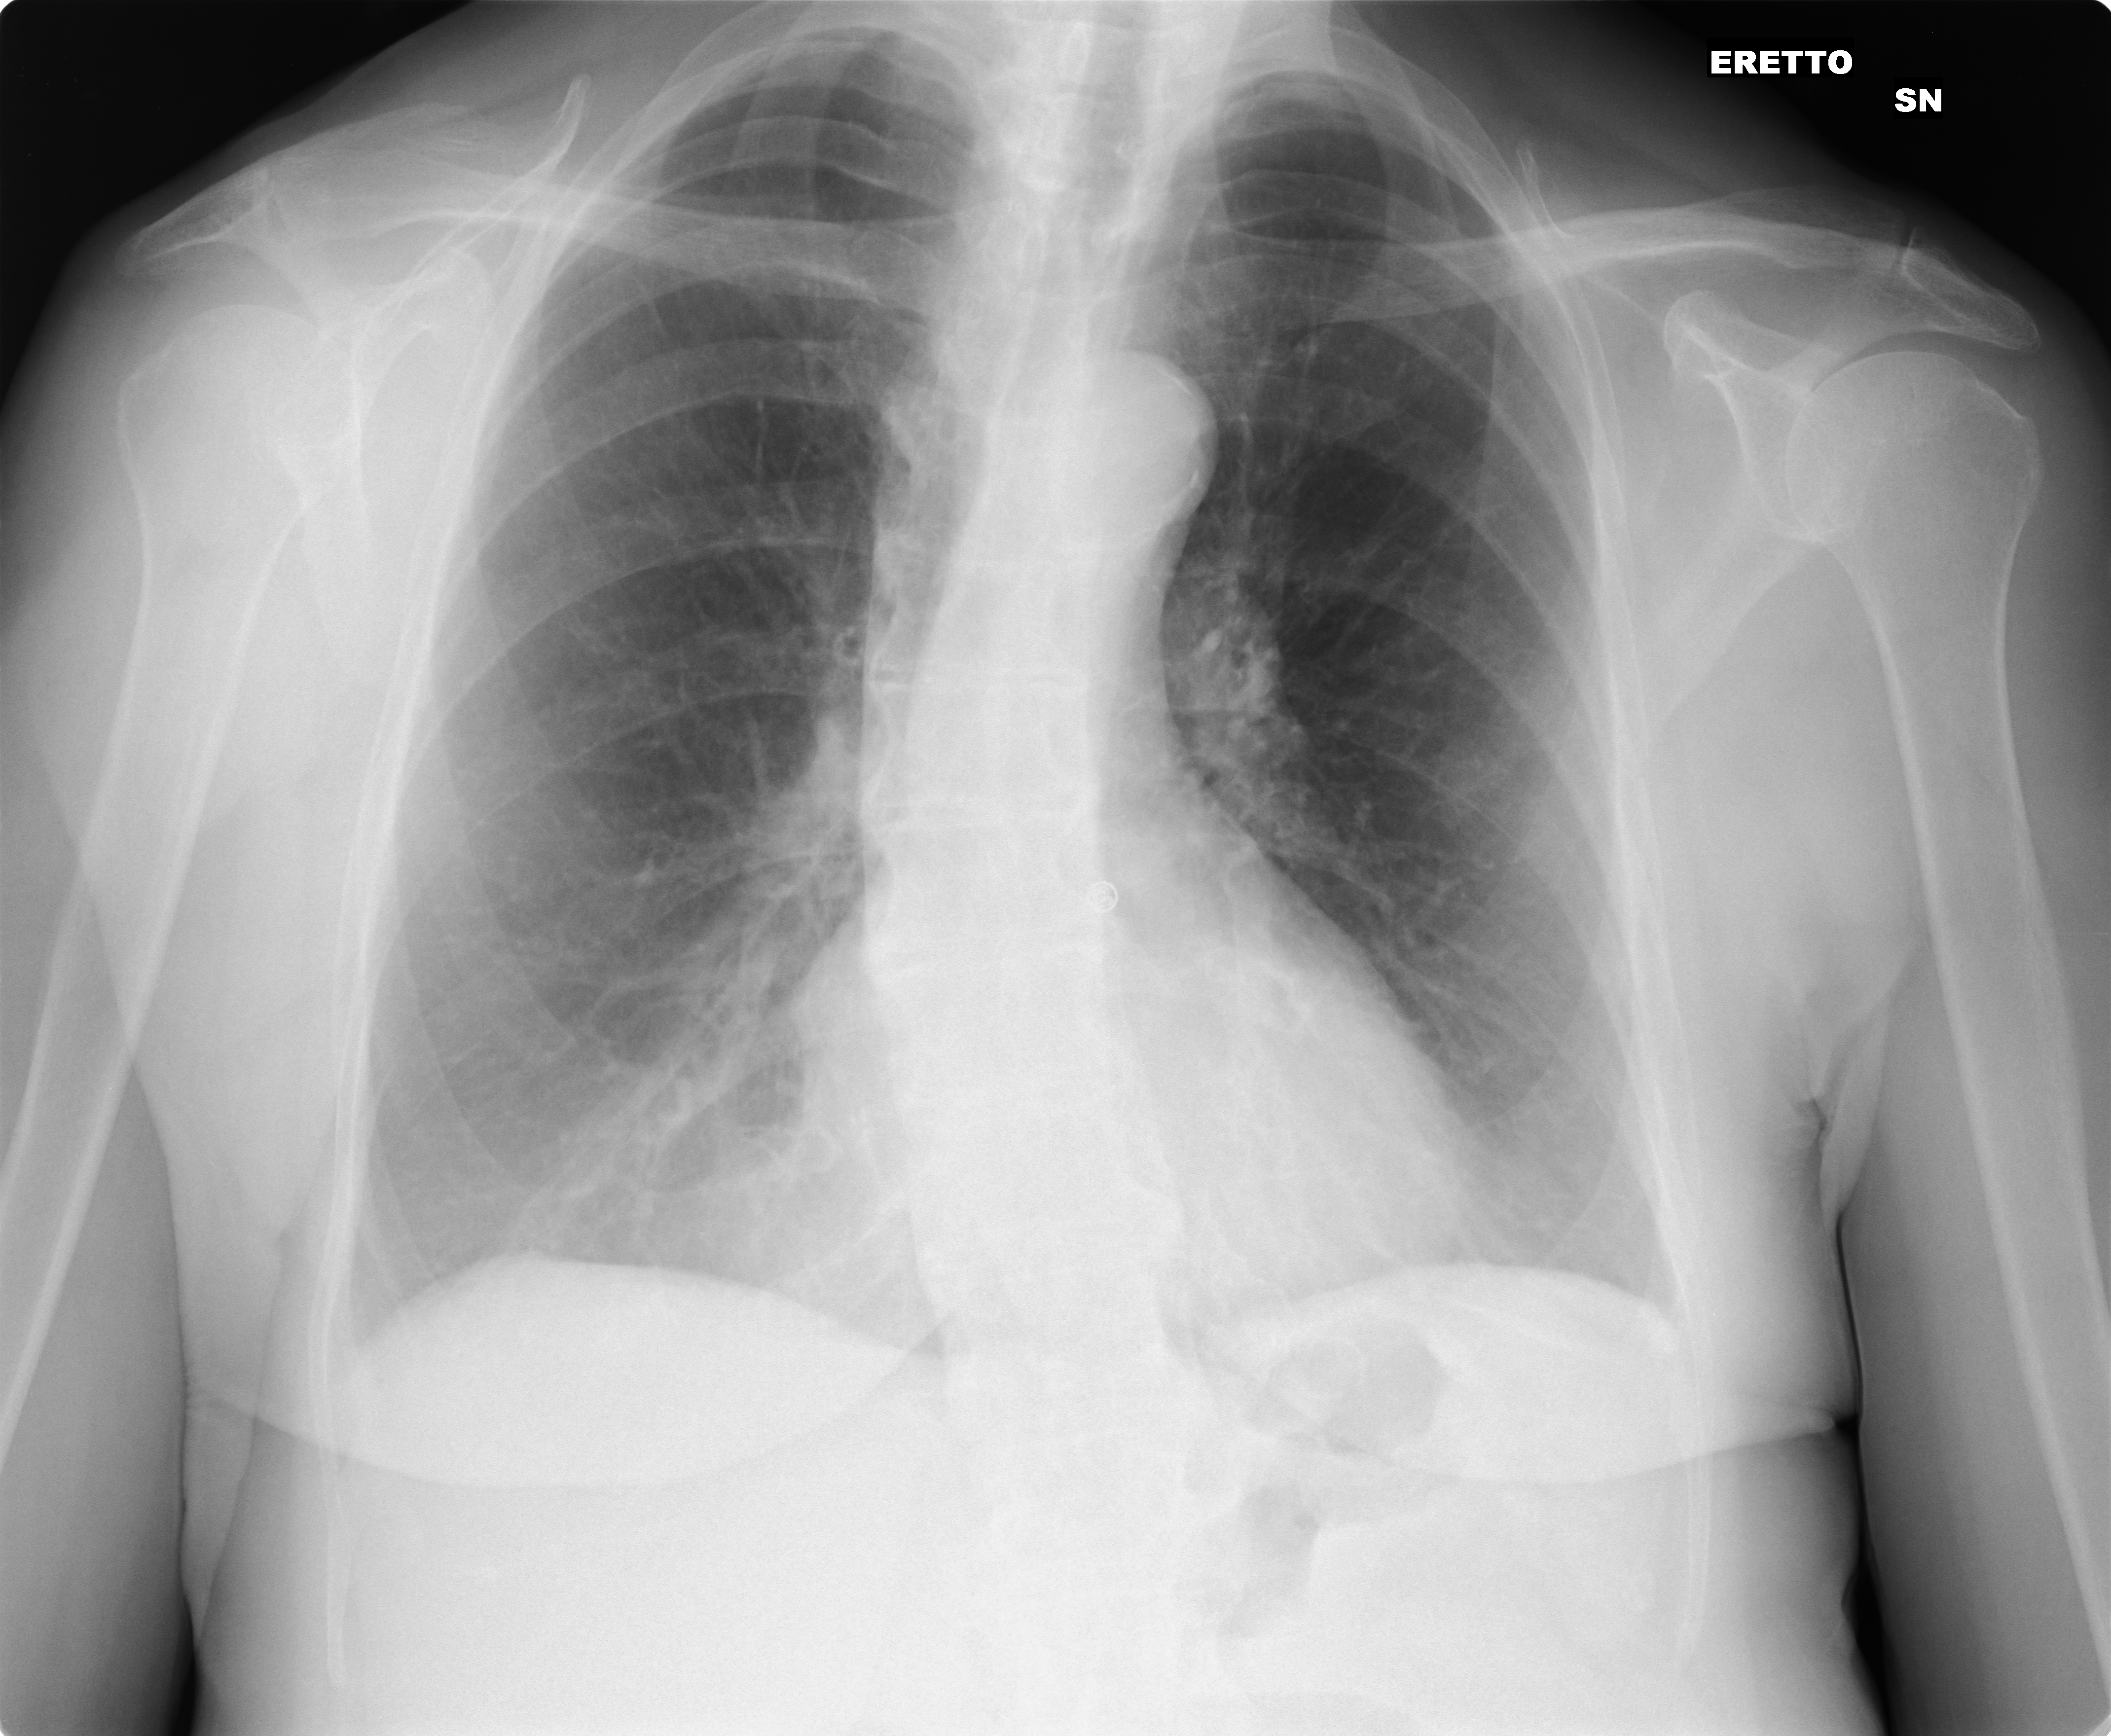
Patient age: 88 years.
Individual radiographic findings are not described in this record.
{"exam": "chest X-ray", "sex": "female", "covid19_swab": "negative", "radiologist_review": "no apparent lung finding recorded"}